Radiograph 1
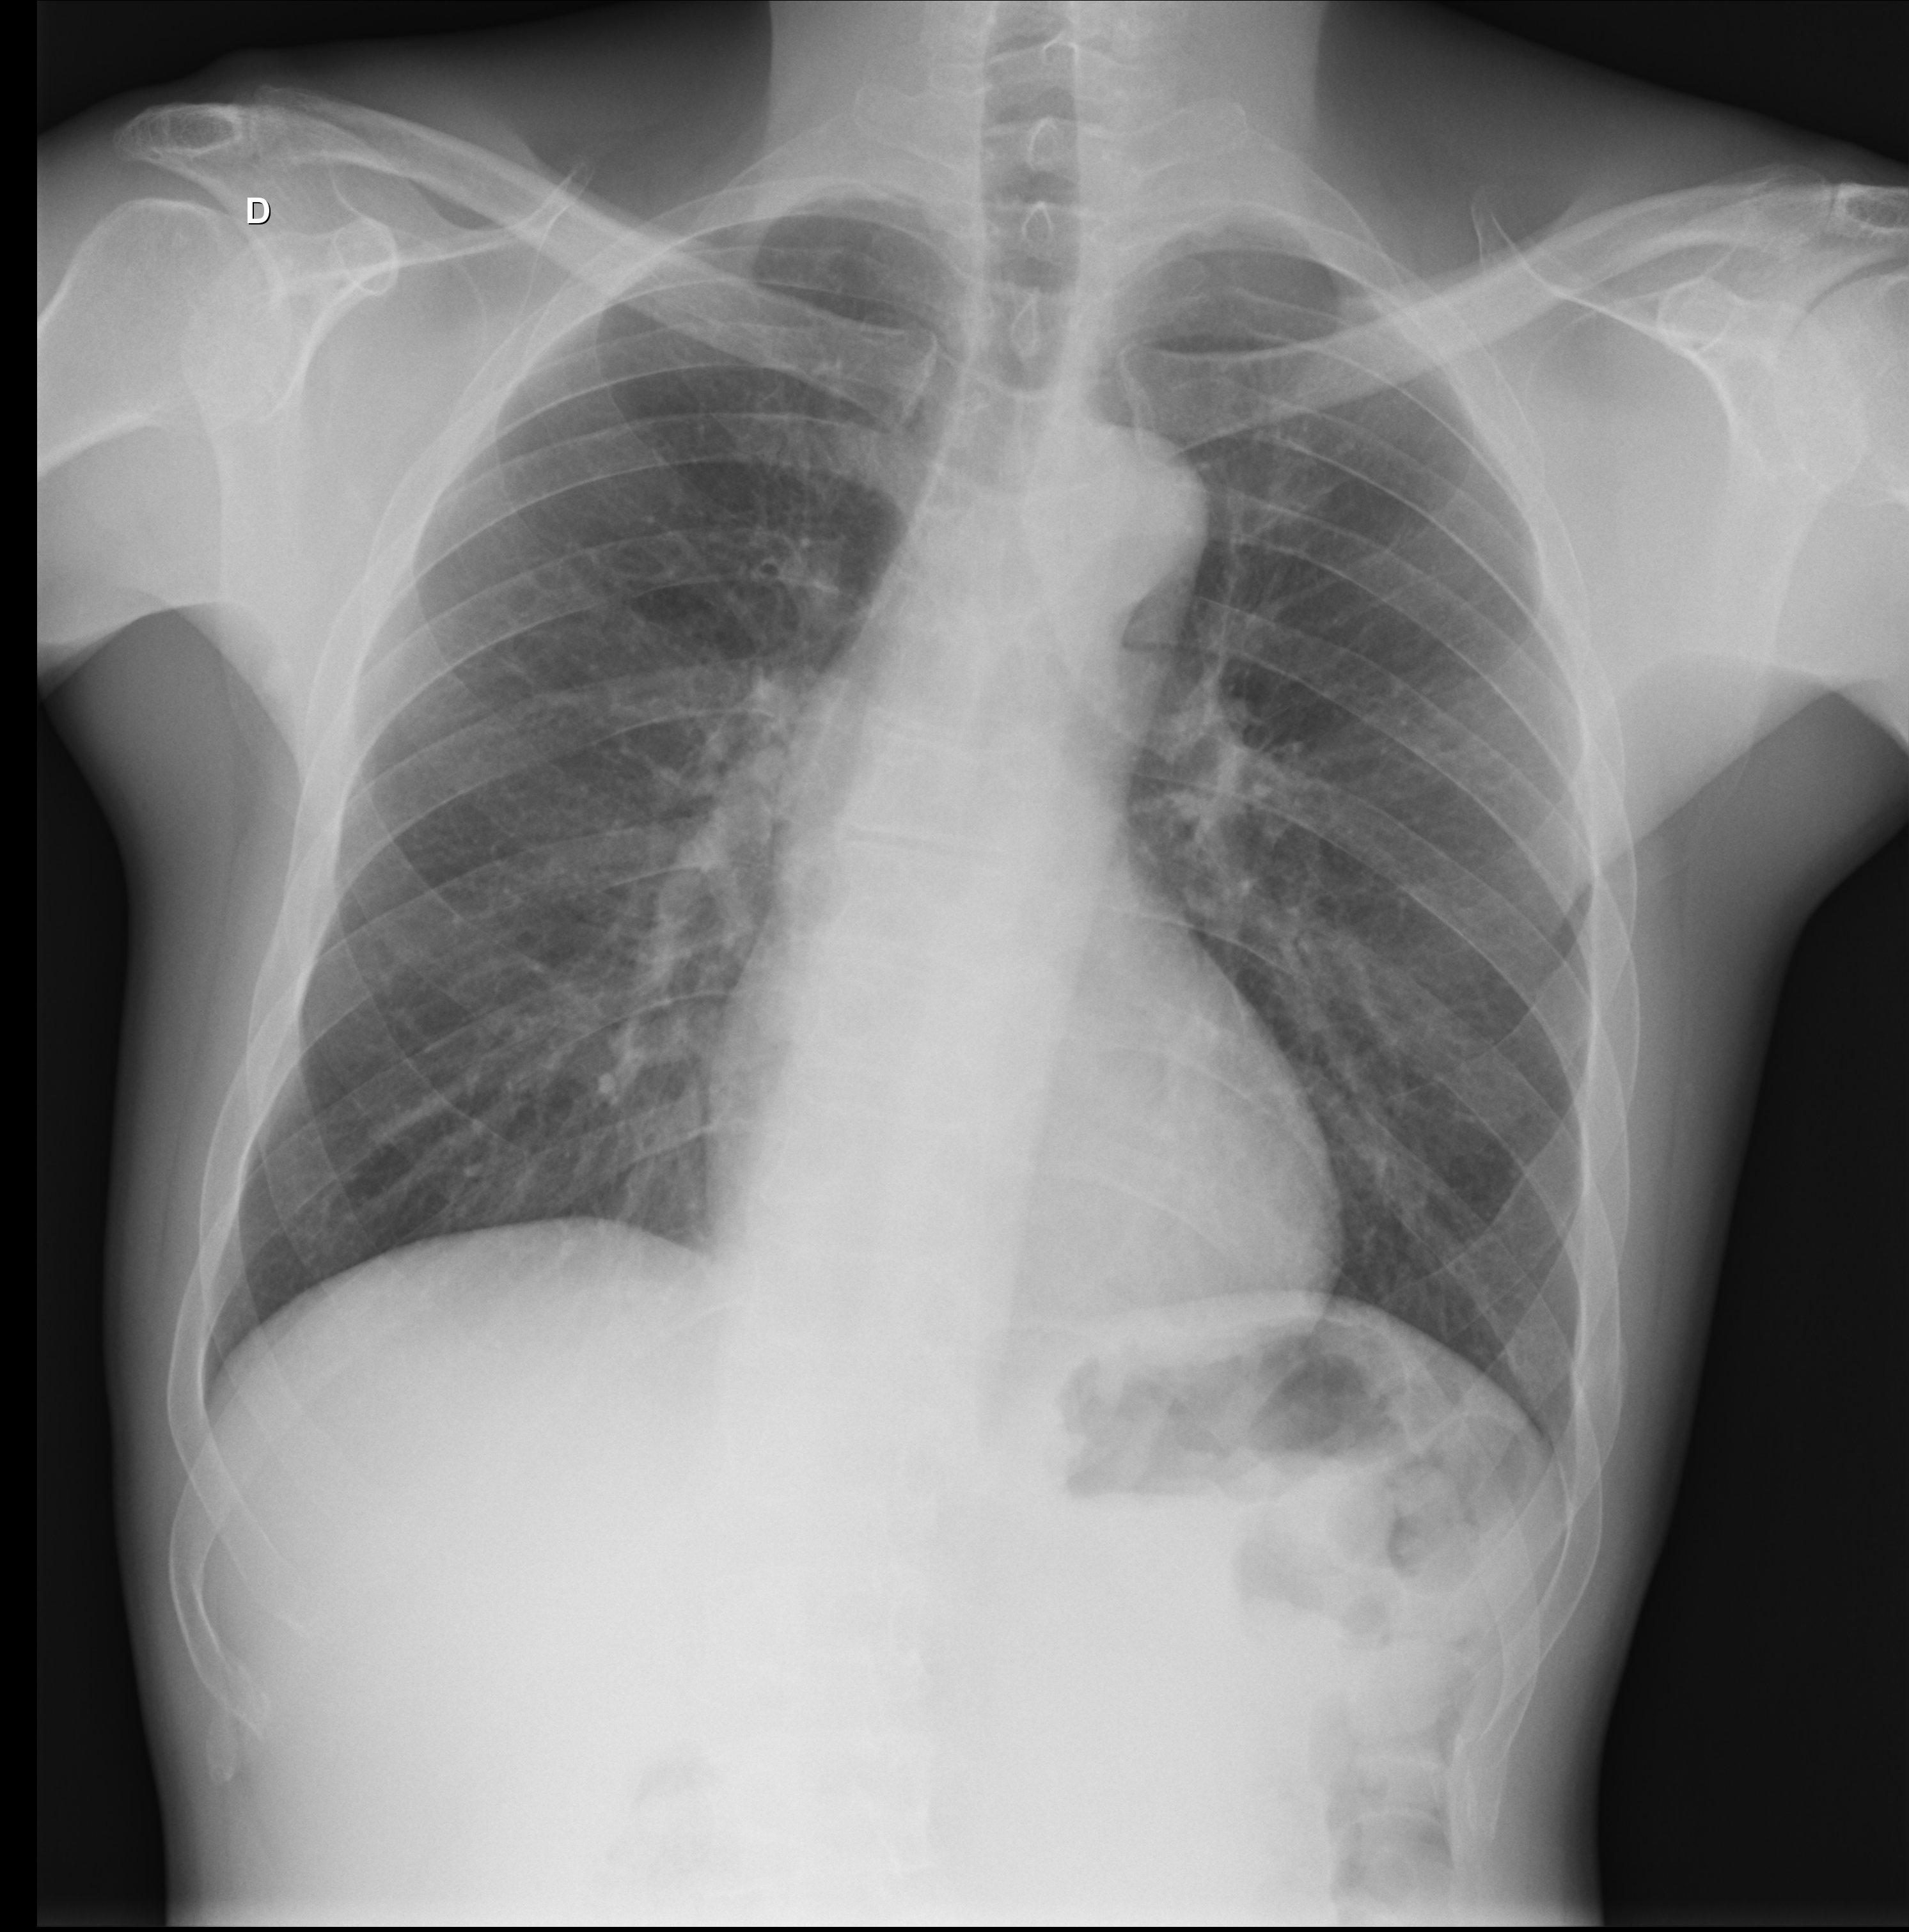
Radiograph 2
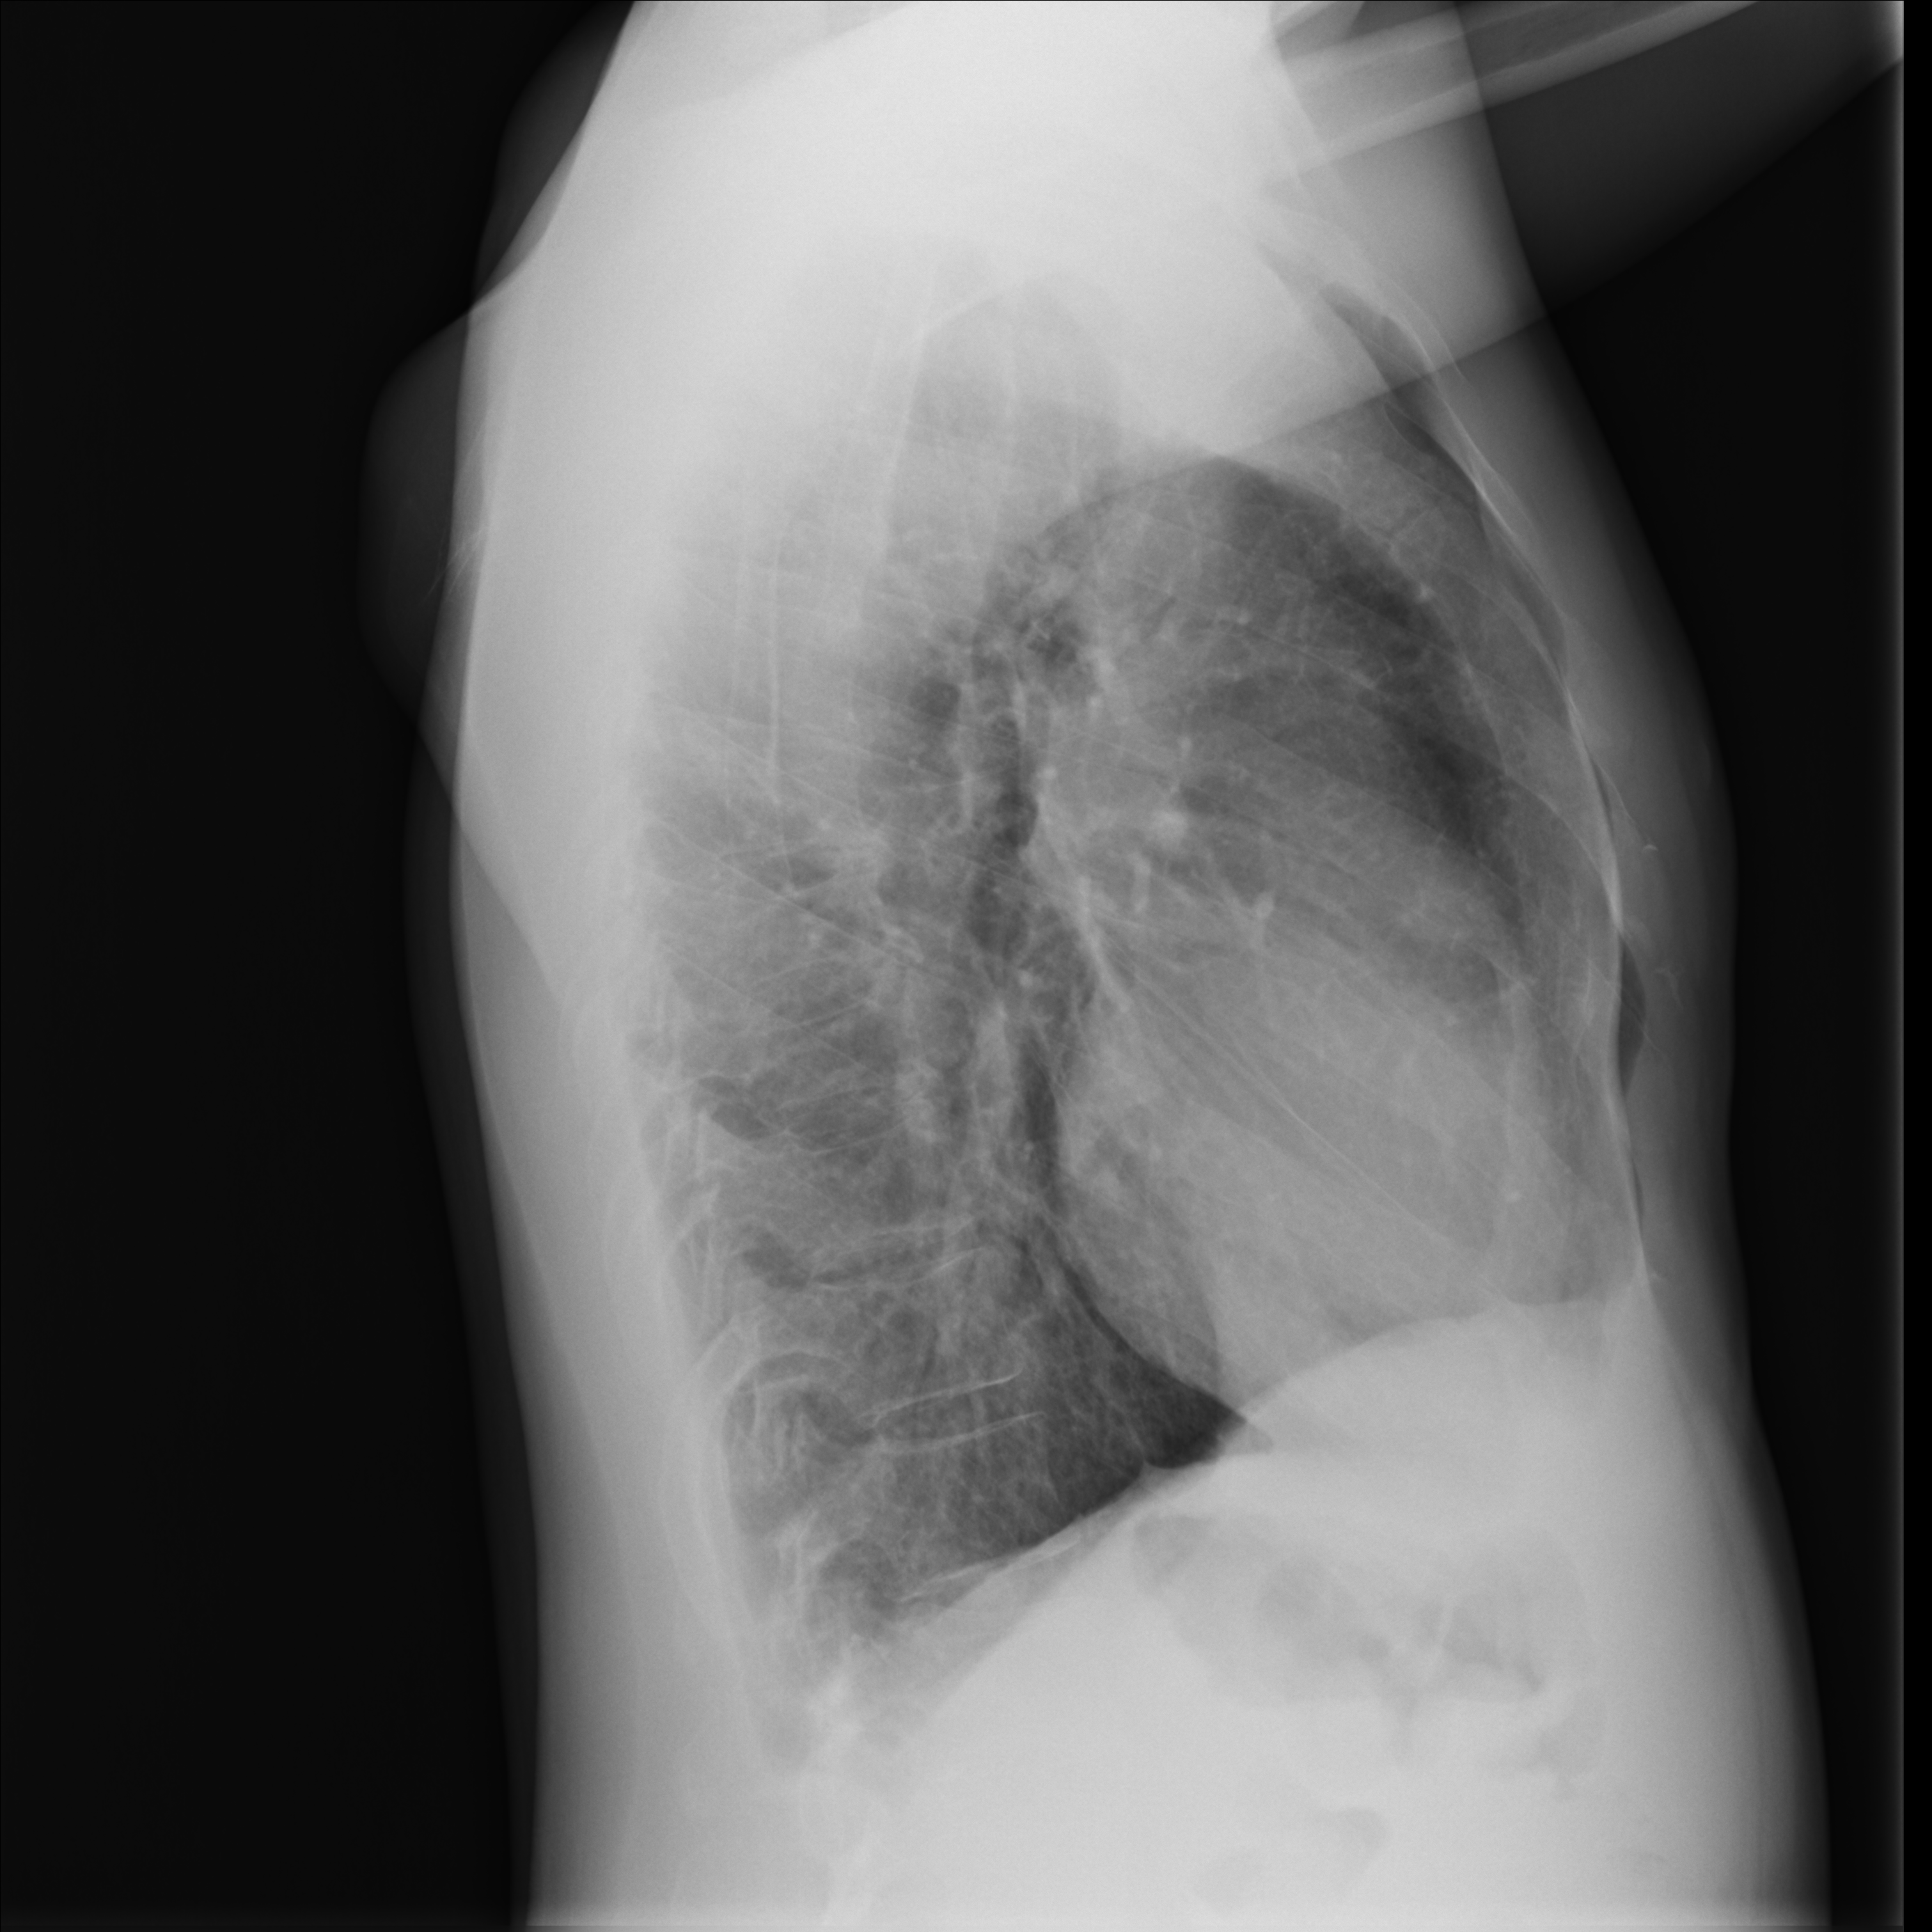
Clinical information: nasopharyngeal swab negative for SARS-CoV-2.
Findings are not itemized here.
Chest X-ray, two images: PA (Radiograph 1), lateral (Radiograph 2).
According to the record, there is no apparent lung pathology.